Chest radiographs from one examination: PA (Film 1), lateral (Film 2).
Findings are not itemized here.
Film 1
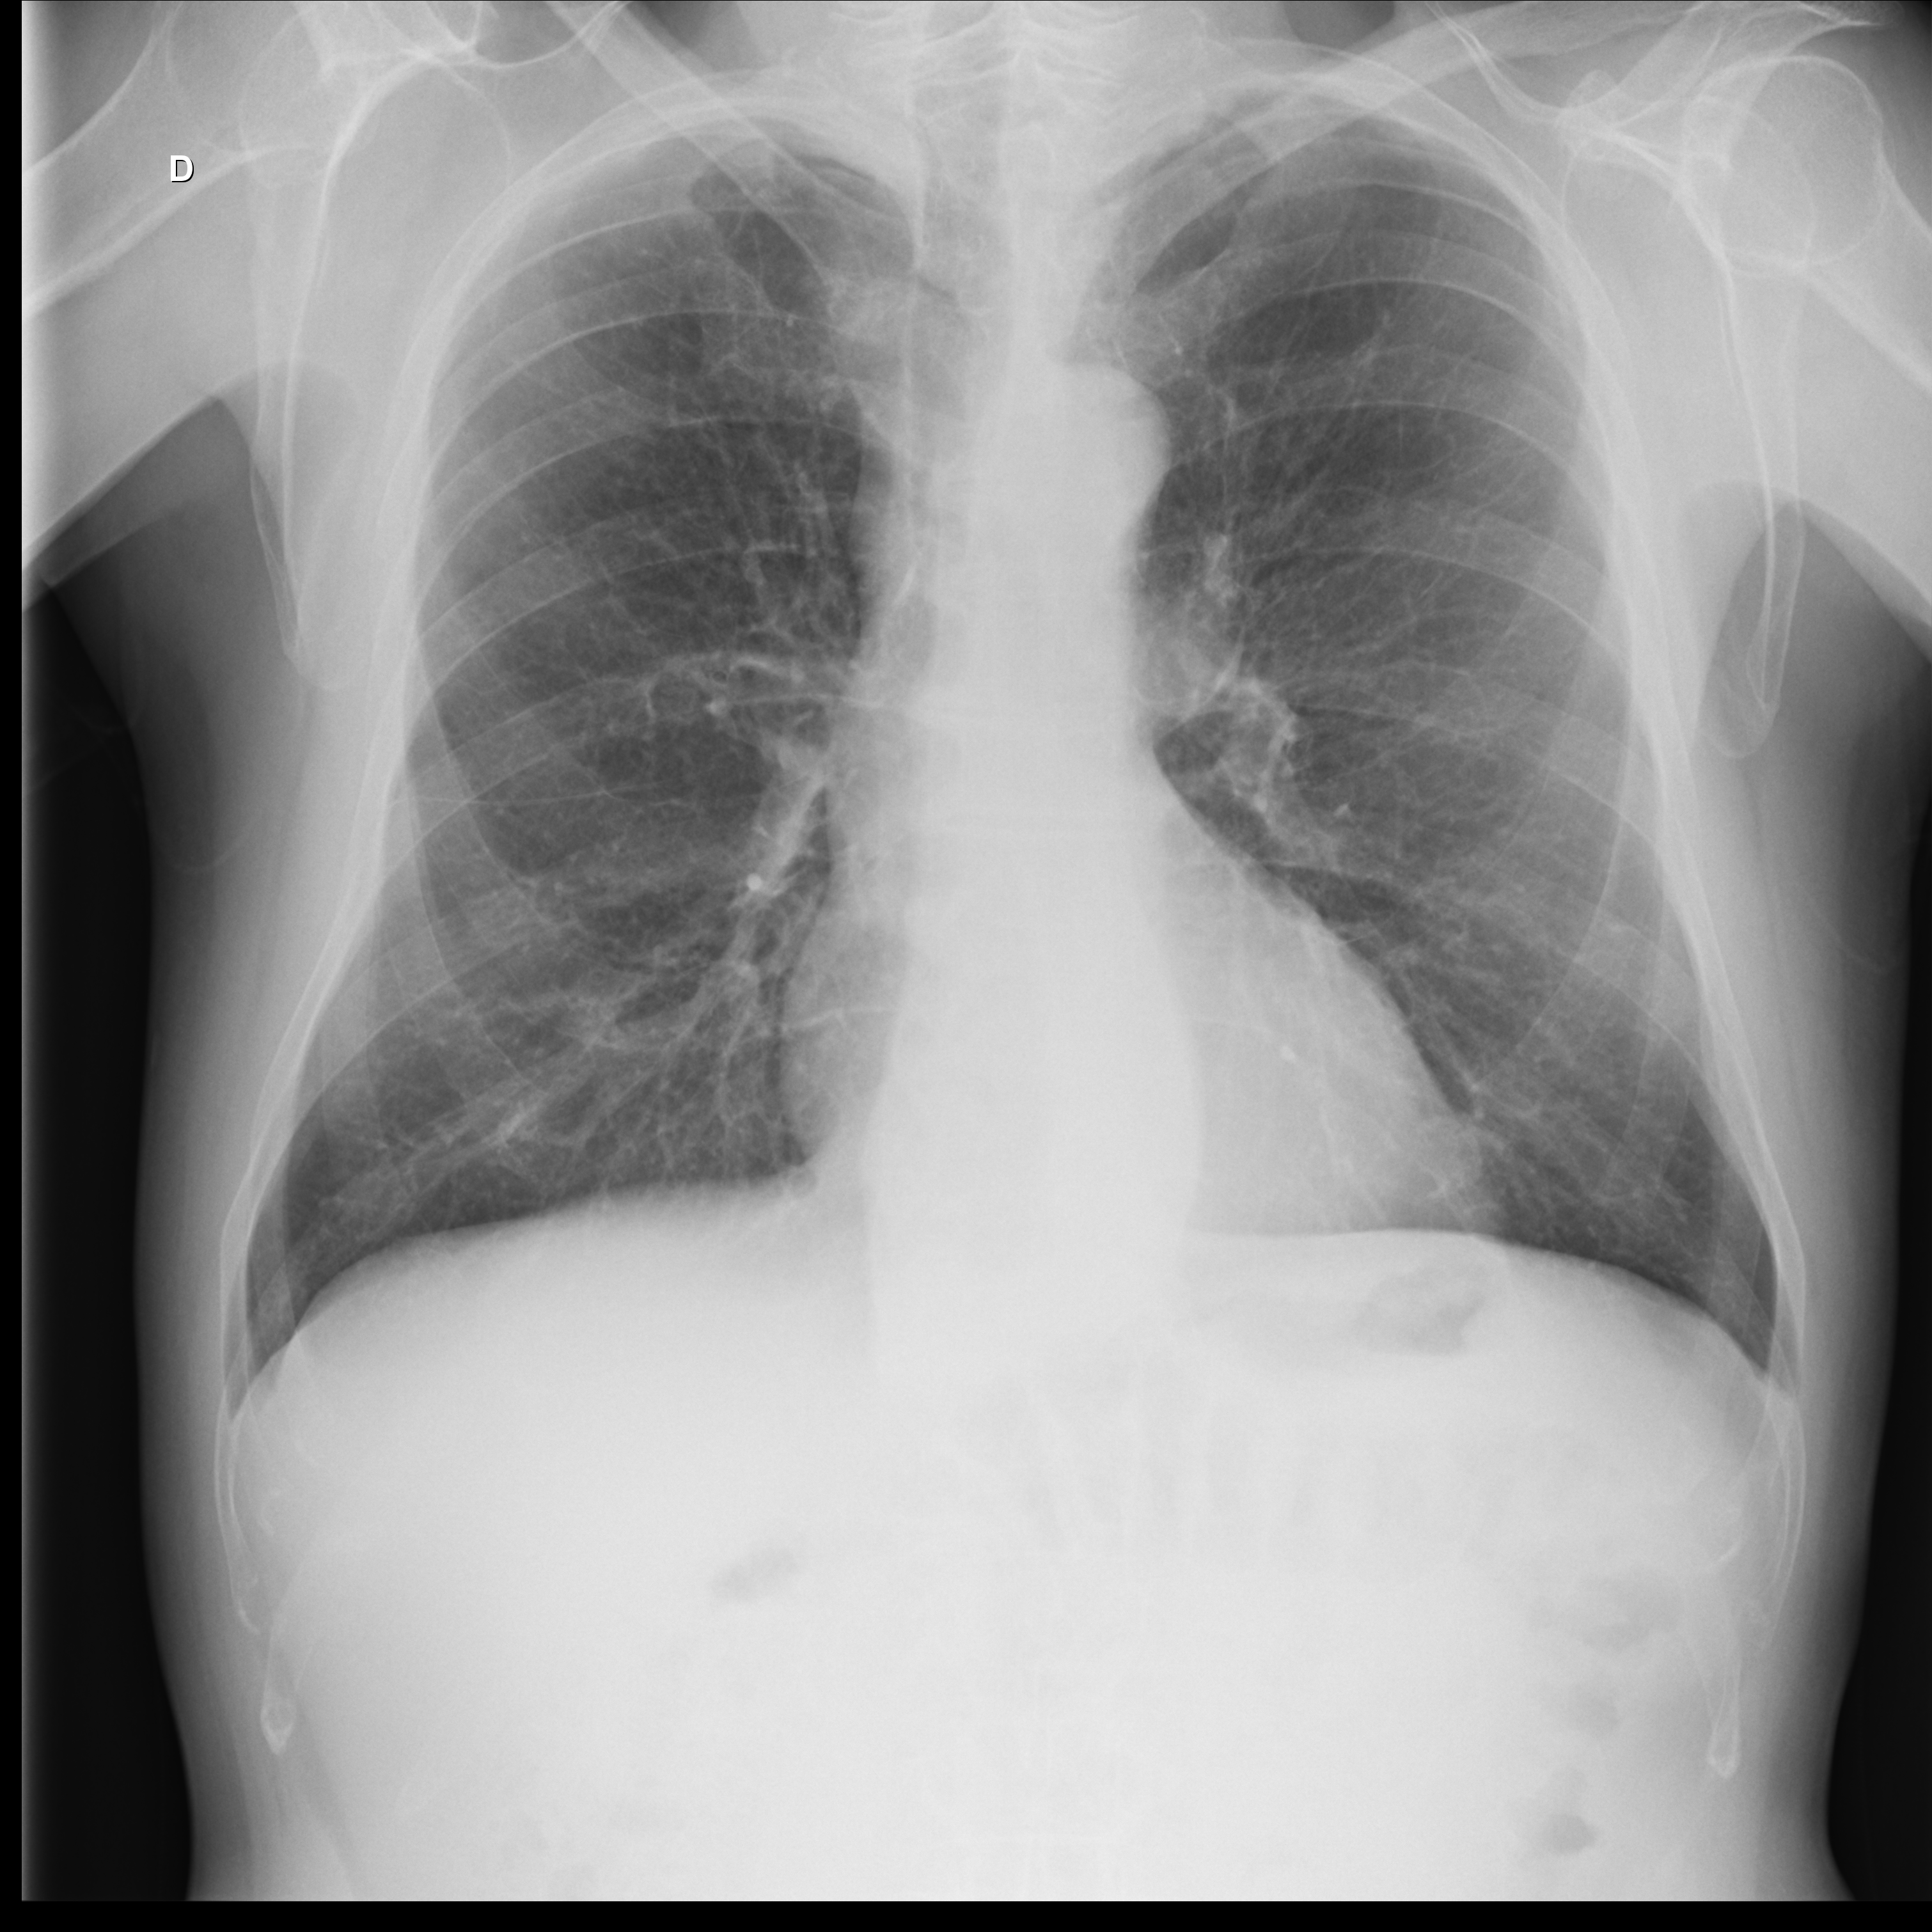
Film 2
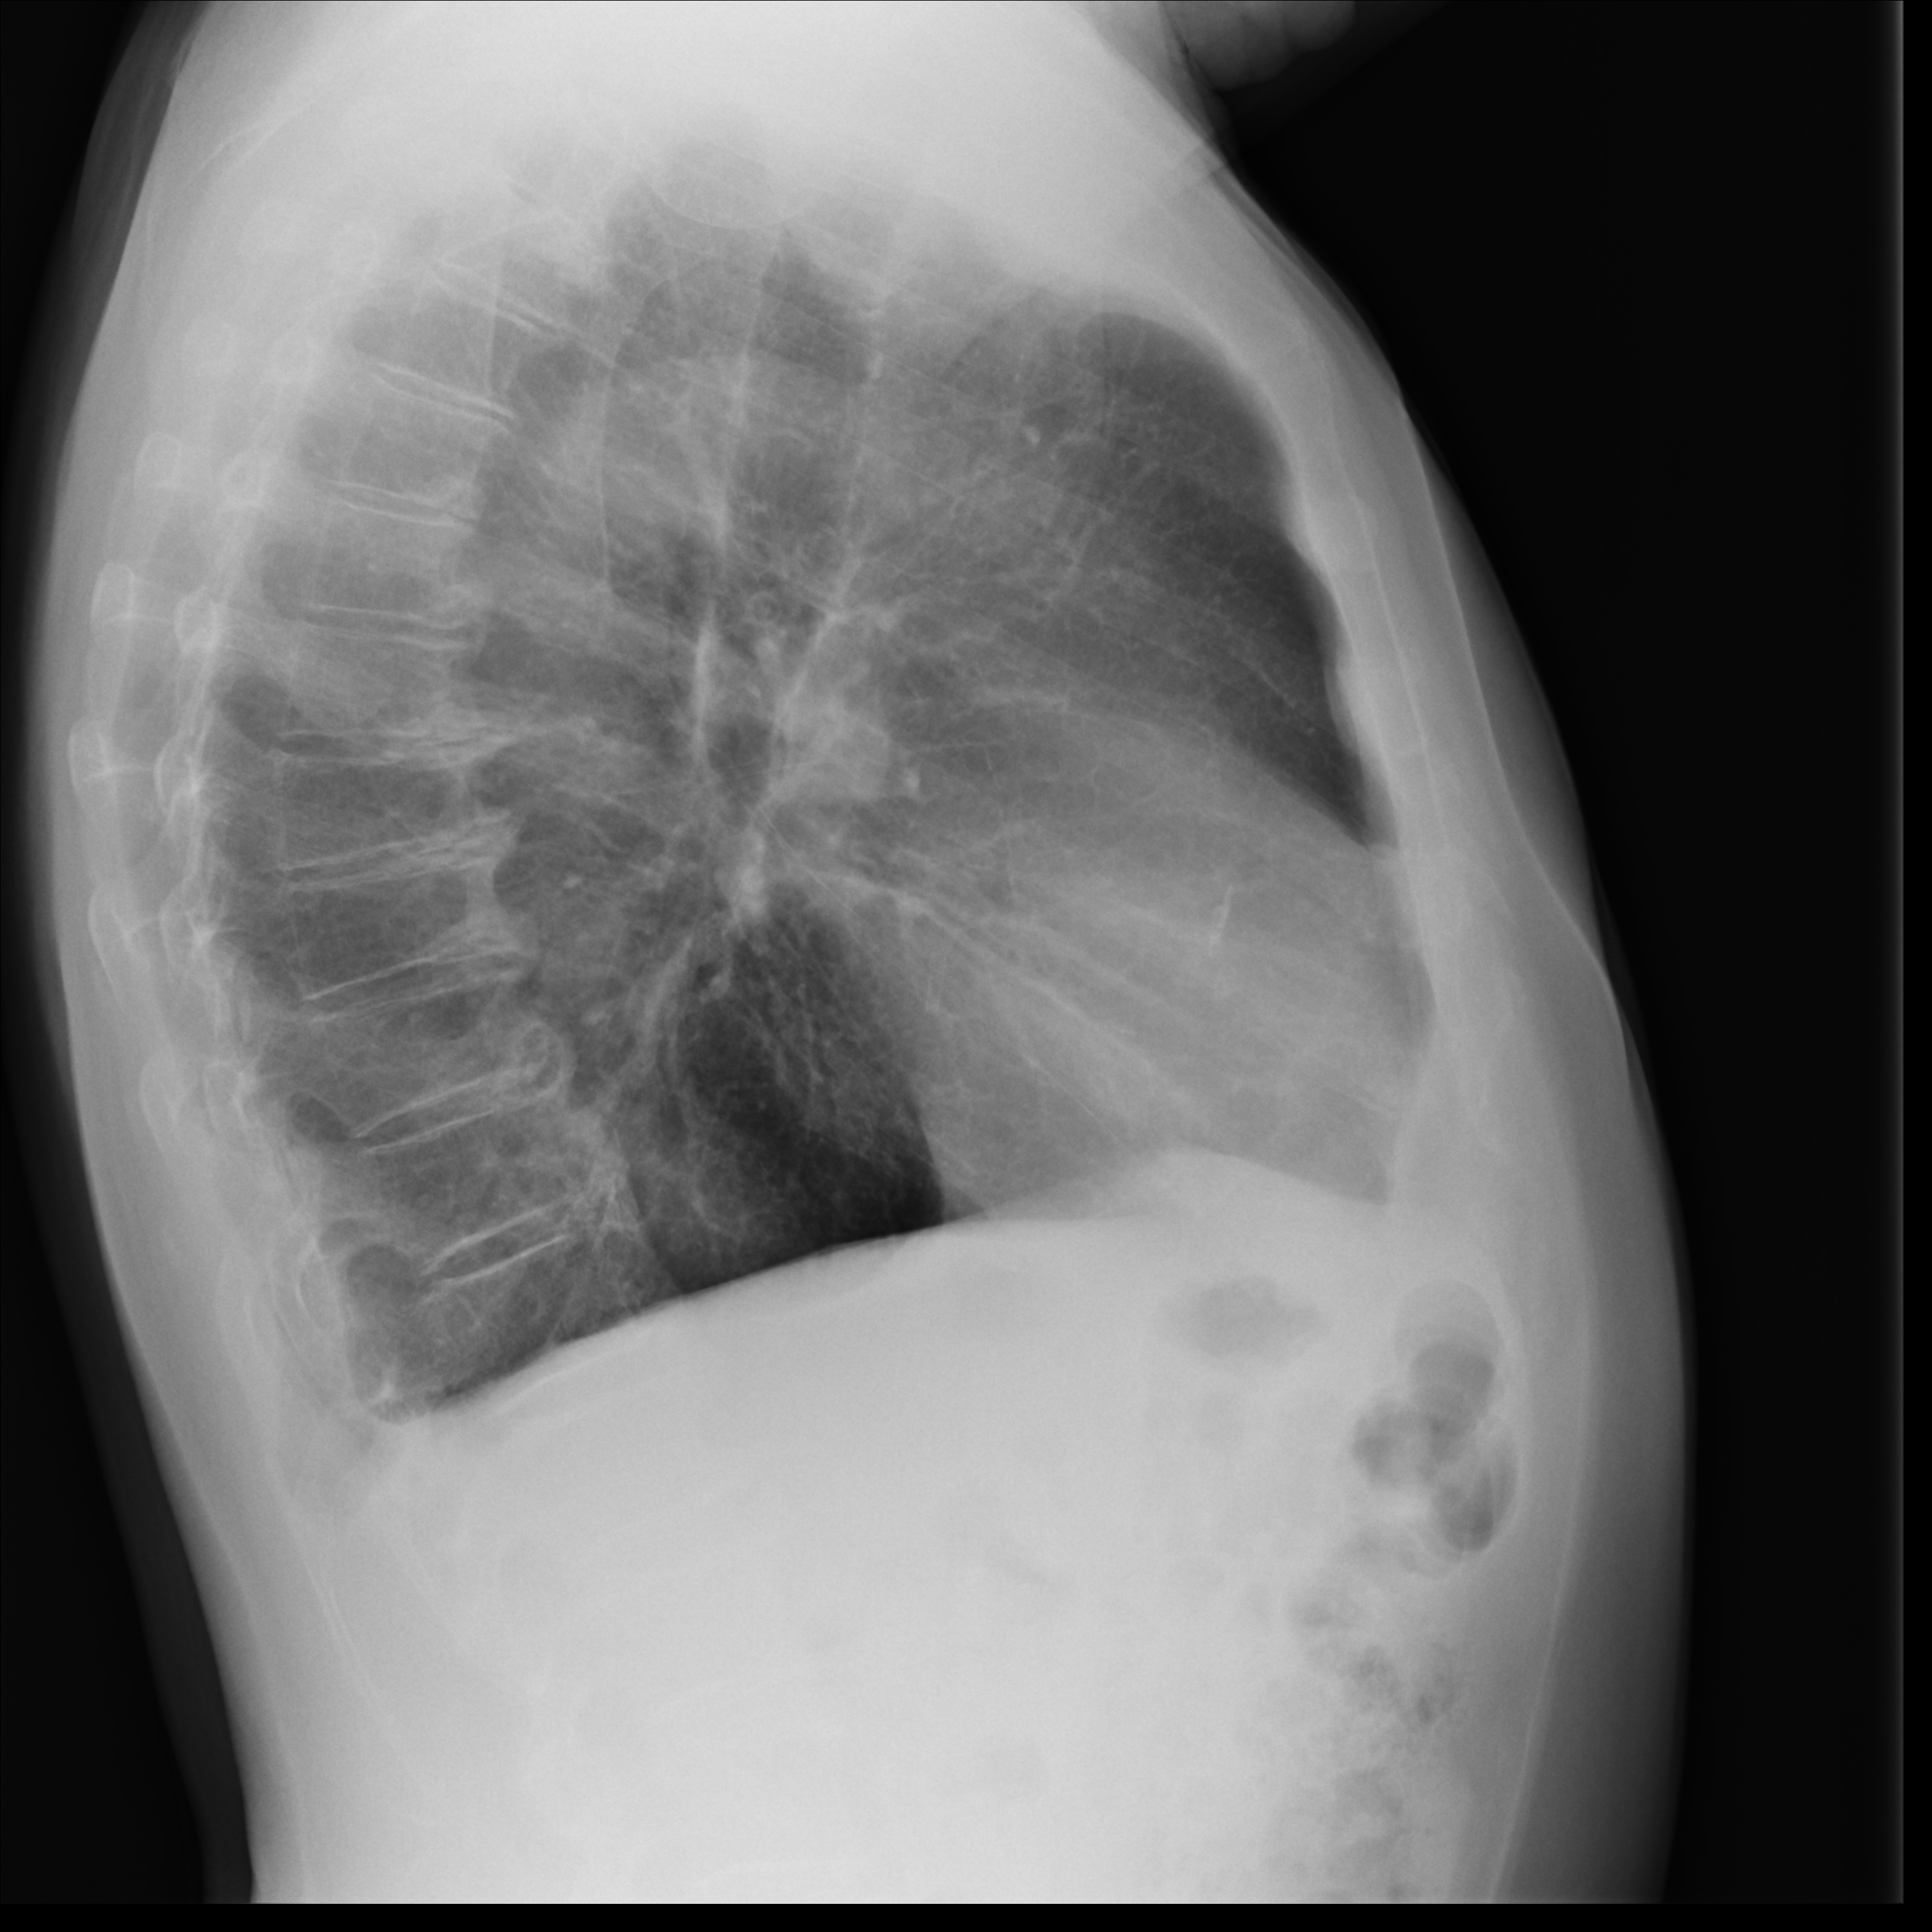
COVID-19 swab: negative
Recorded assessment: abnormal finding present